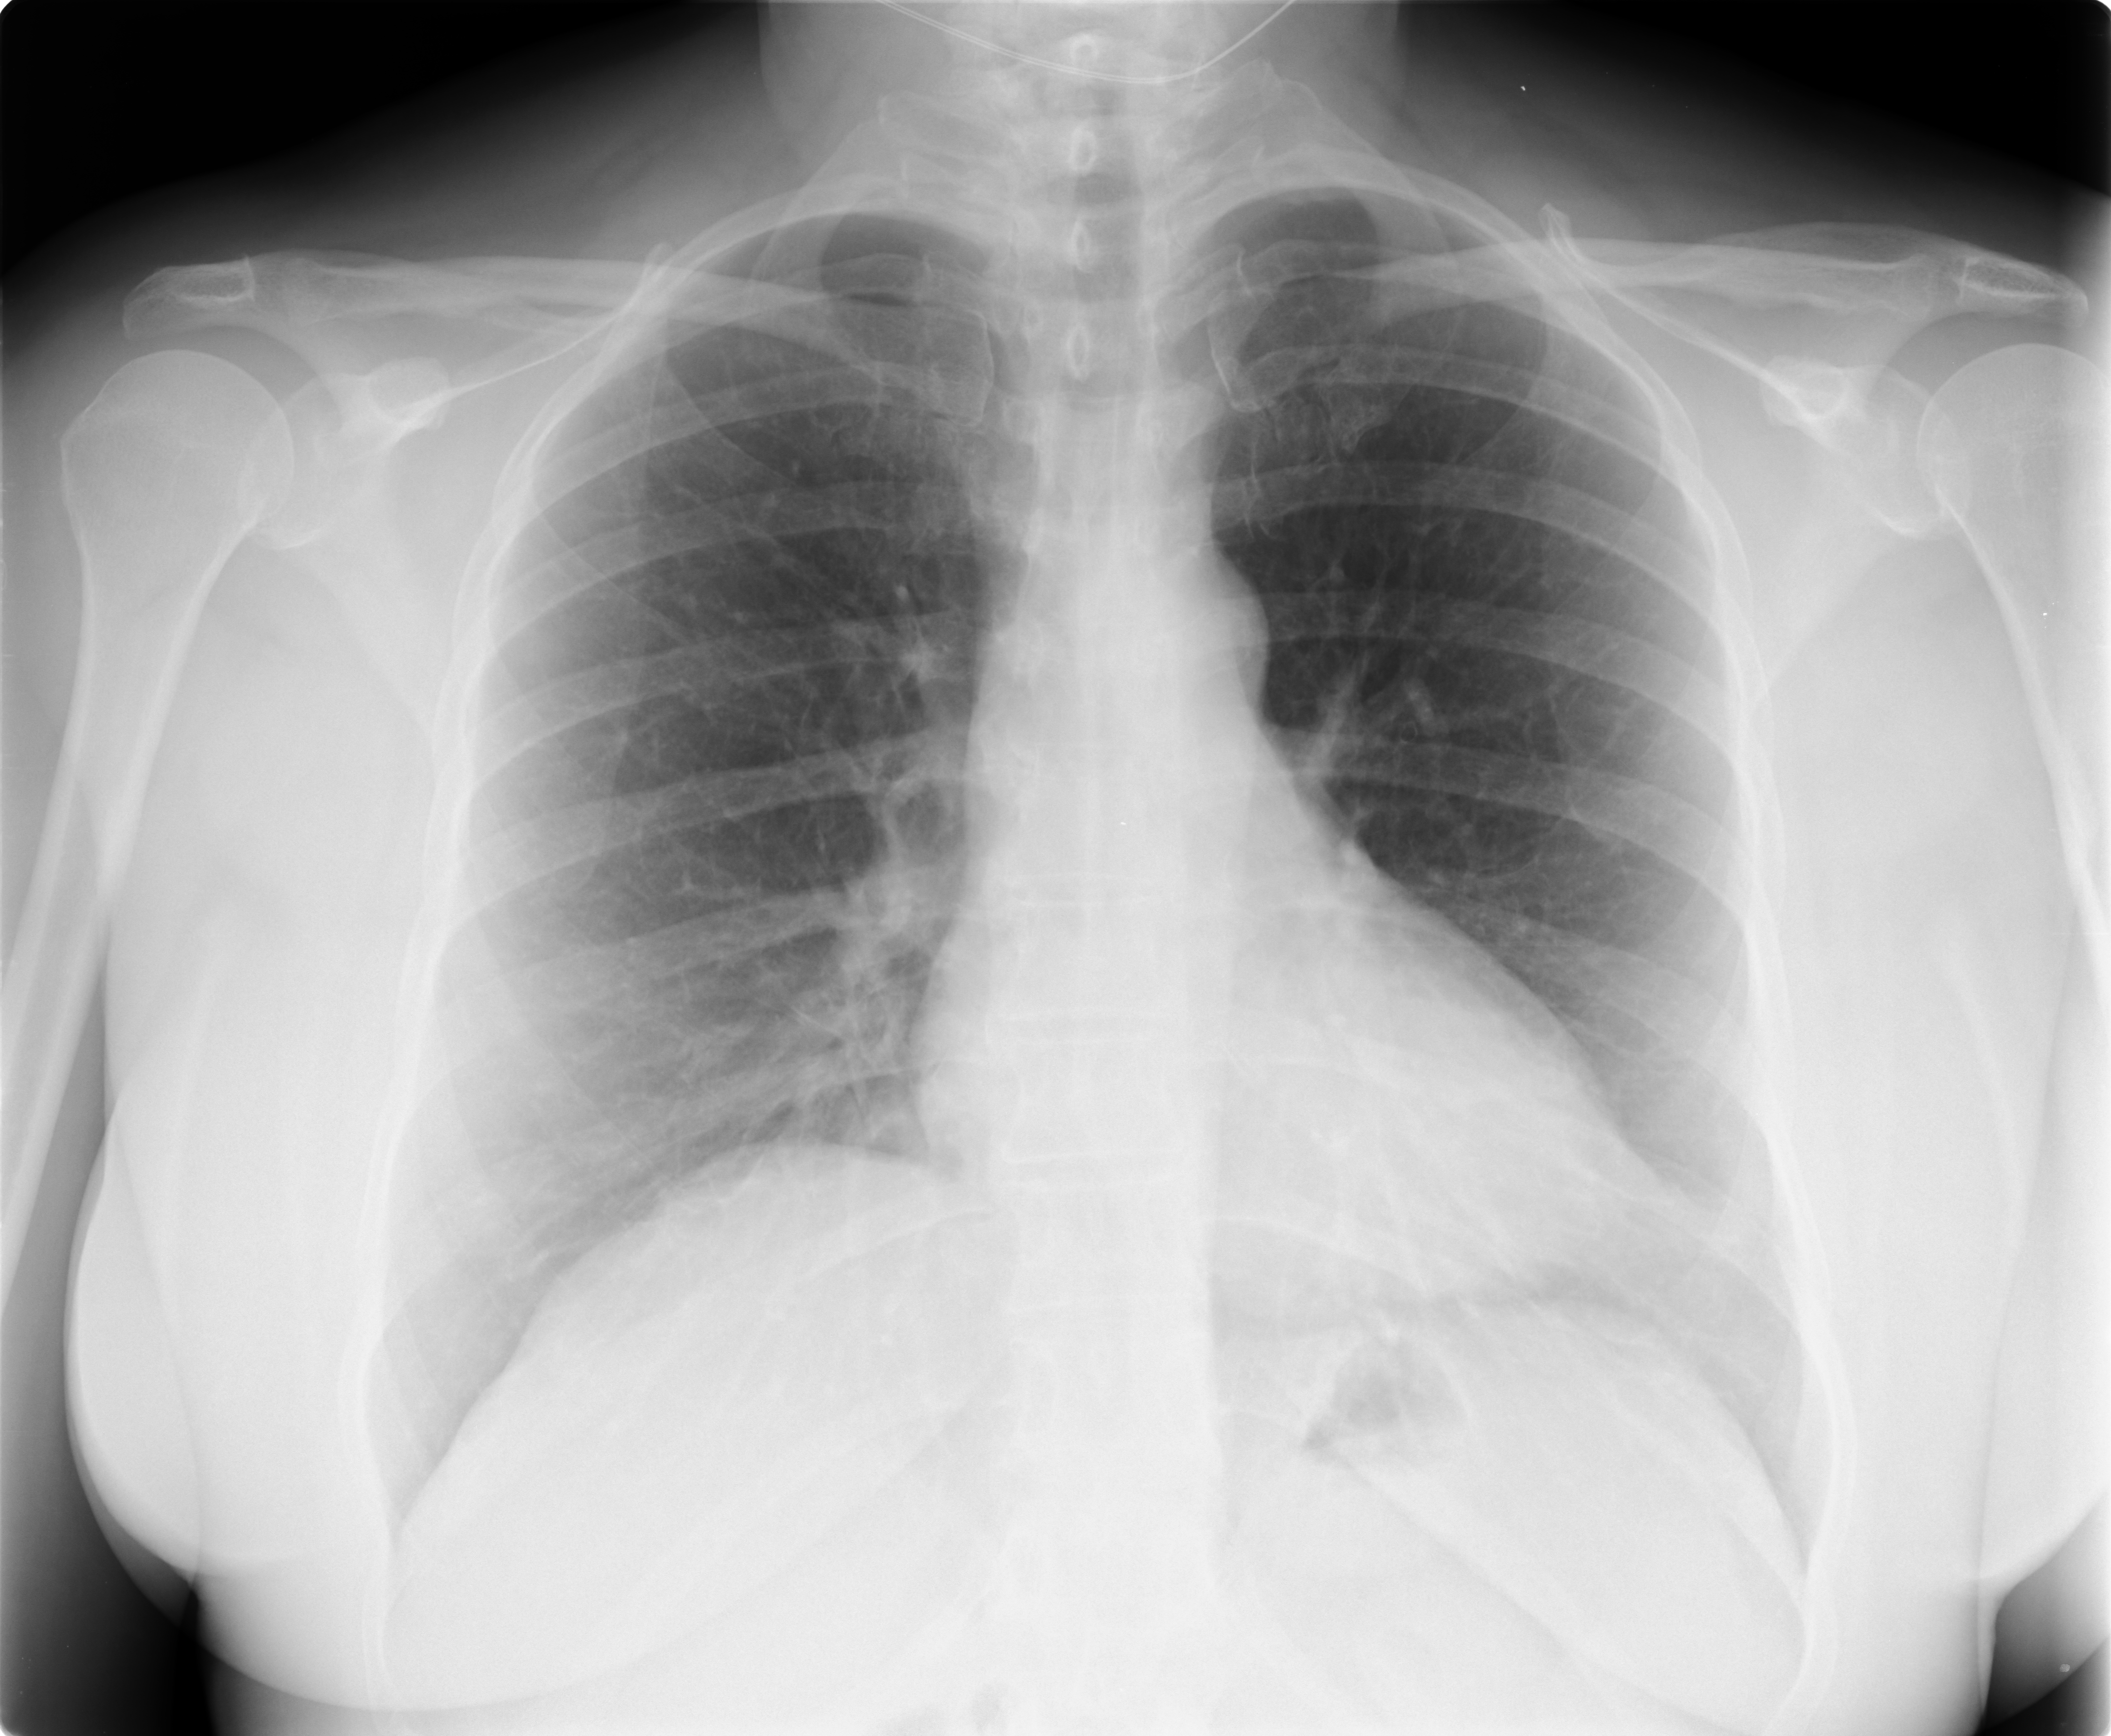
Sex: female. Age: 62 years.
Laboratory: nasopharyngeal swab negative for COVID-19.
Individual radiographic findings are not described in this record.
Radiograph of the thorax.
Review by radiologists found no apparent lung pathology.